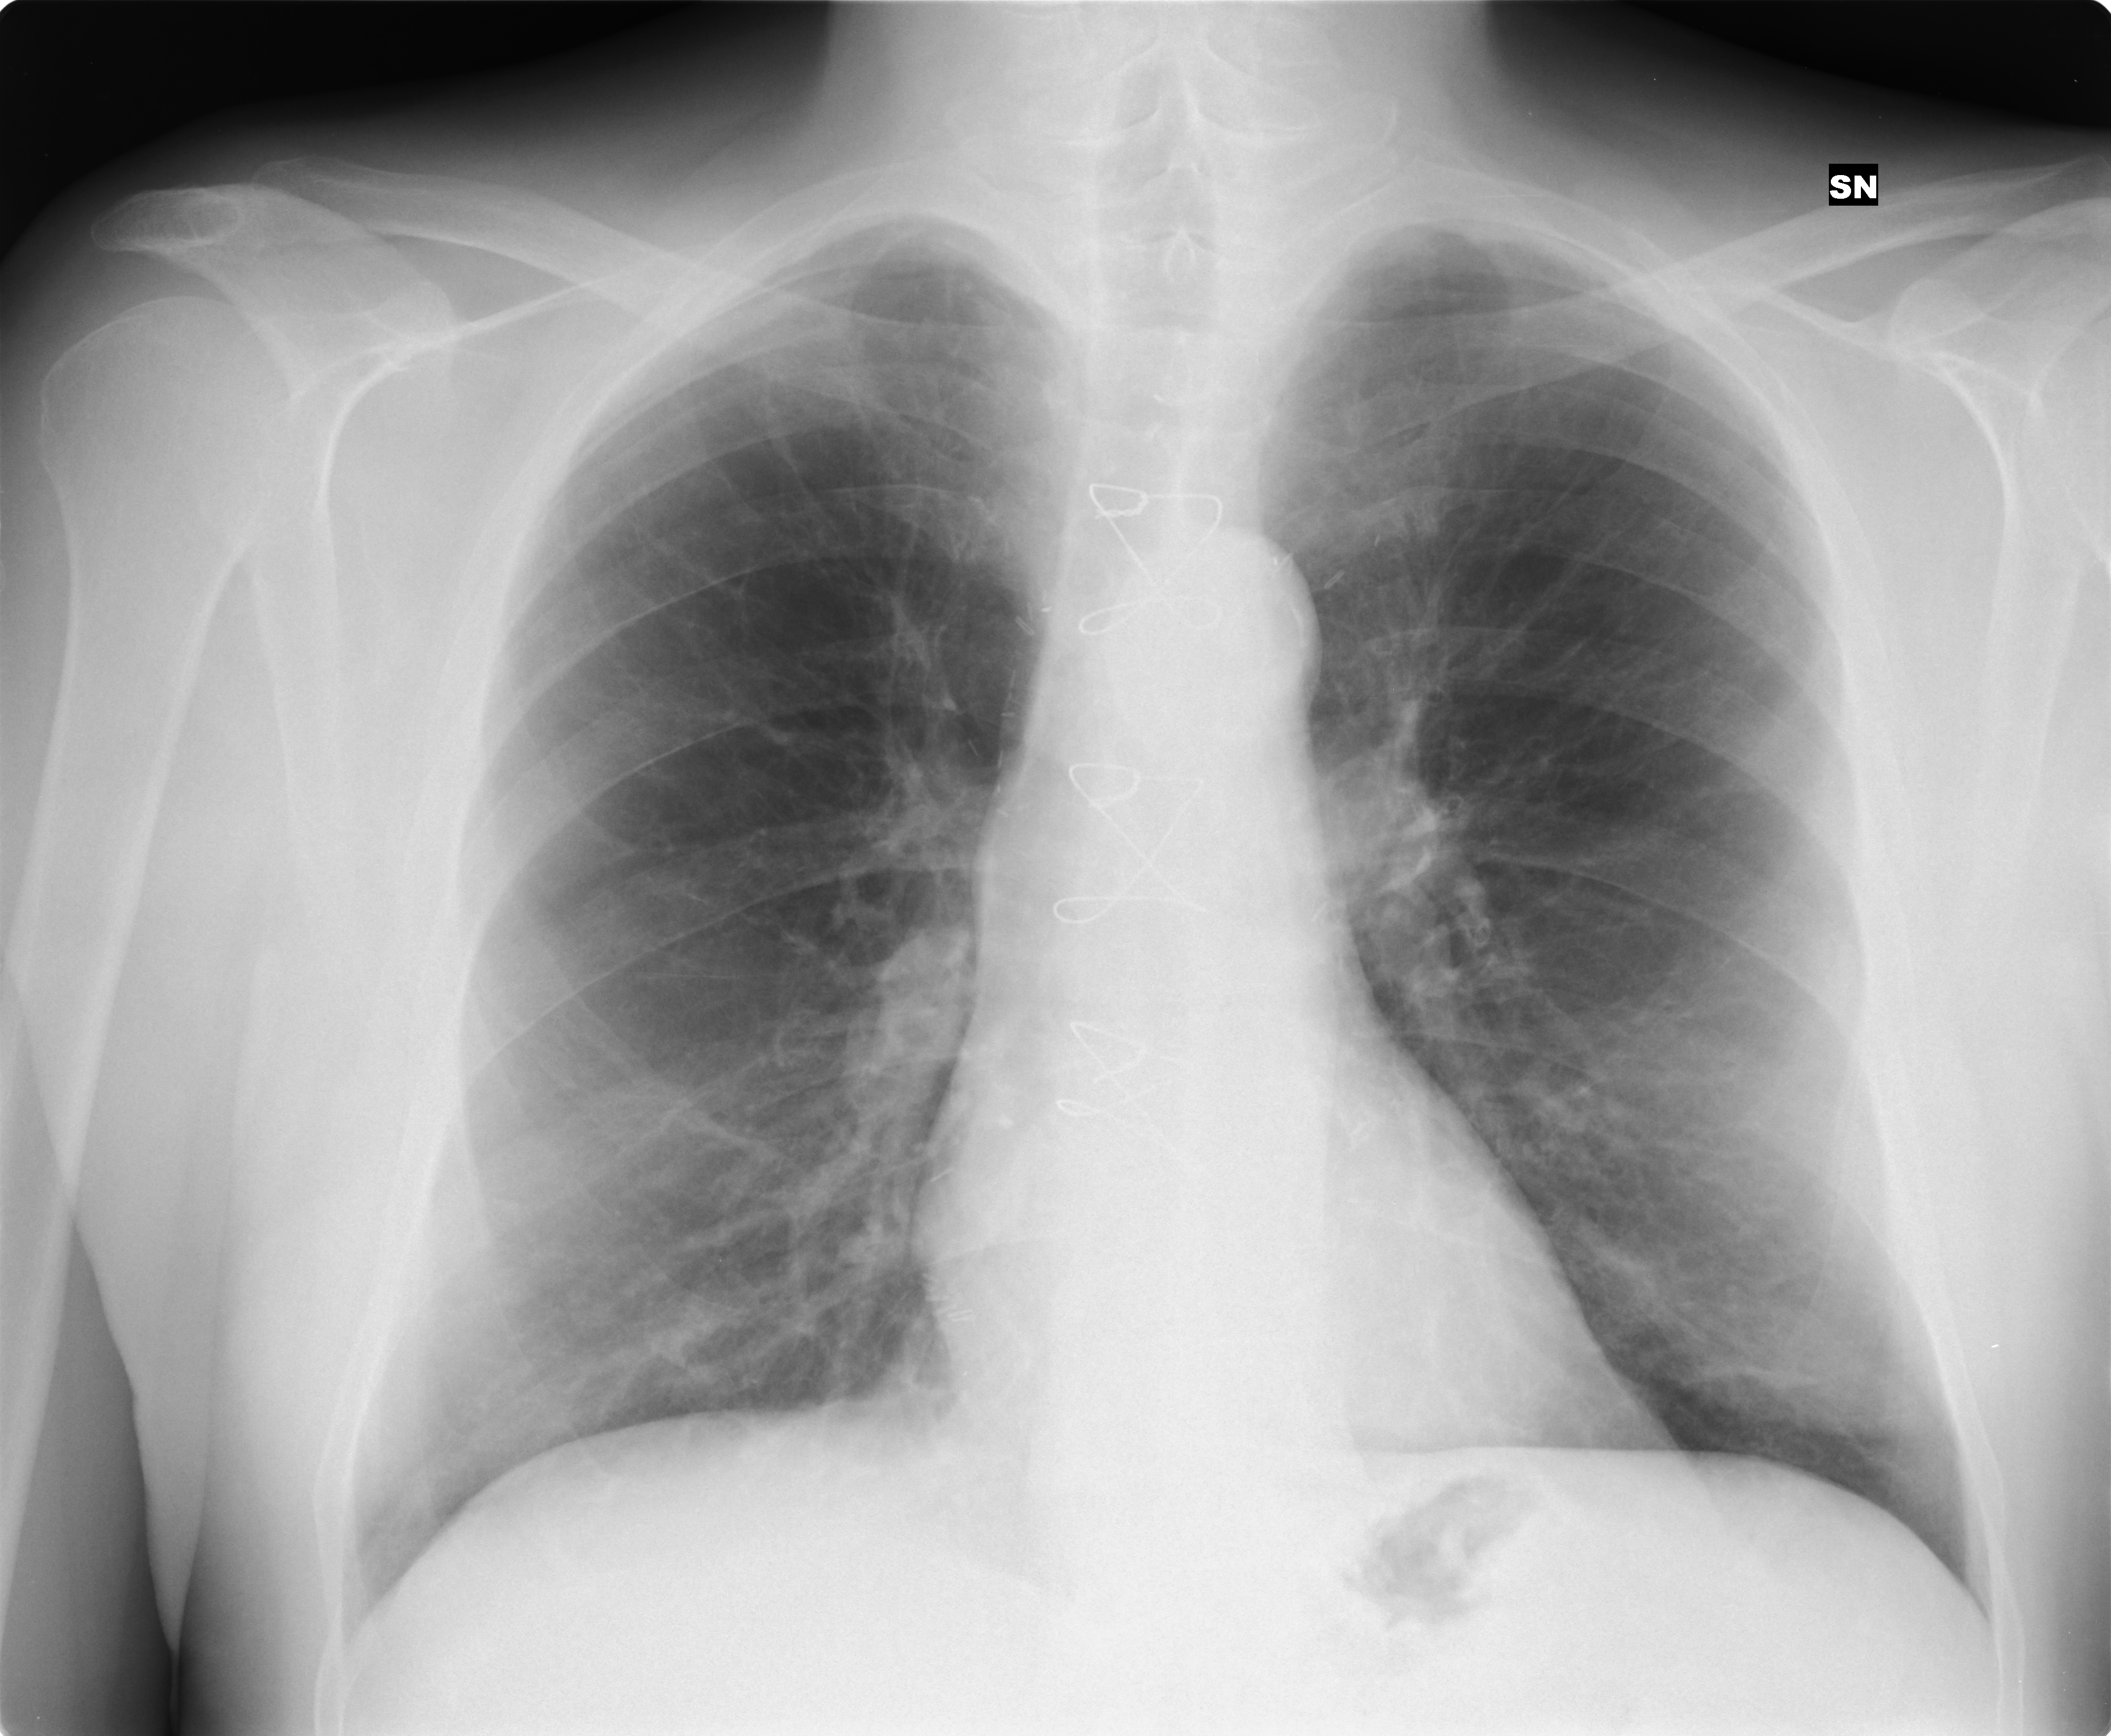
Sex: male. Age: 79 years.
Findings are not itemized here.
Chest X-ray.
SARS-CoV-2 swab:
Negative.
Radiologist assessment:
No apparent lung pathology.